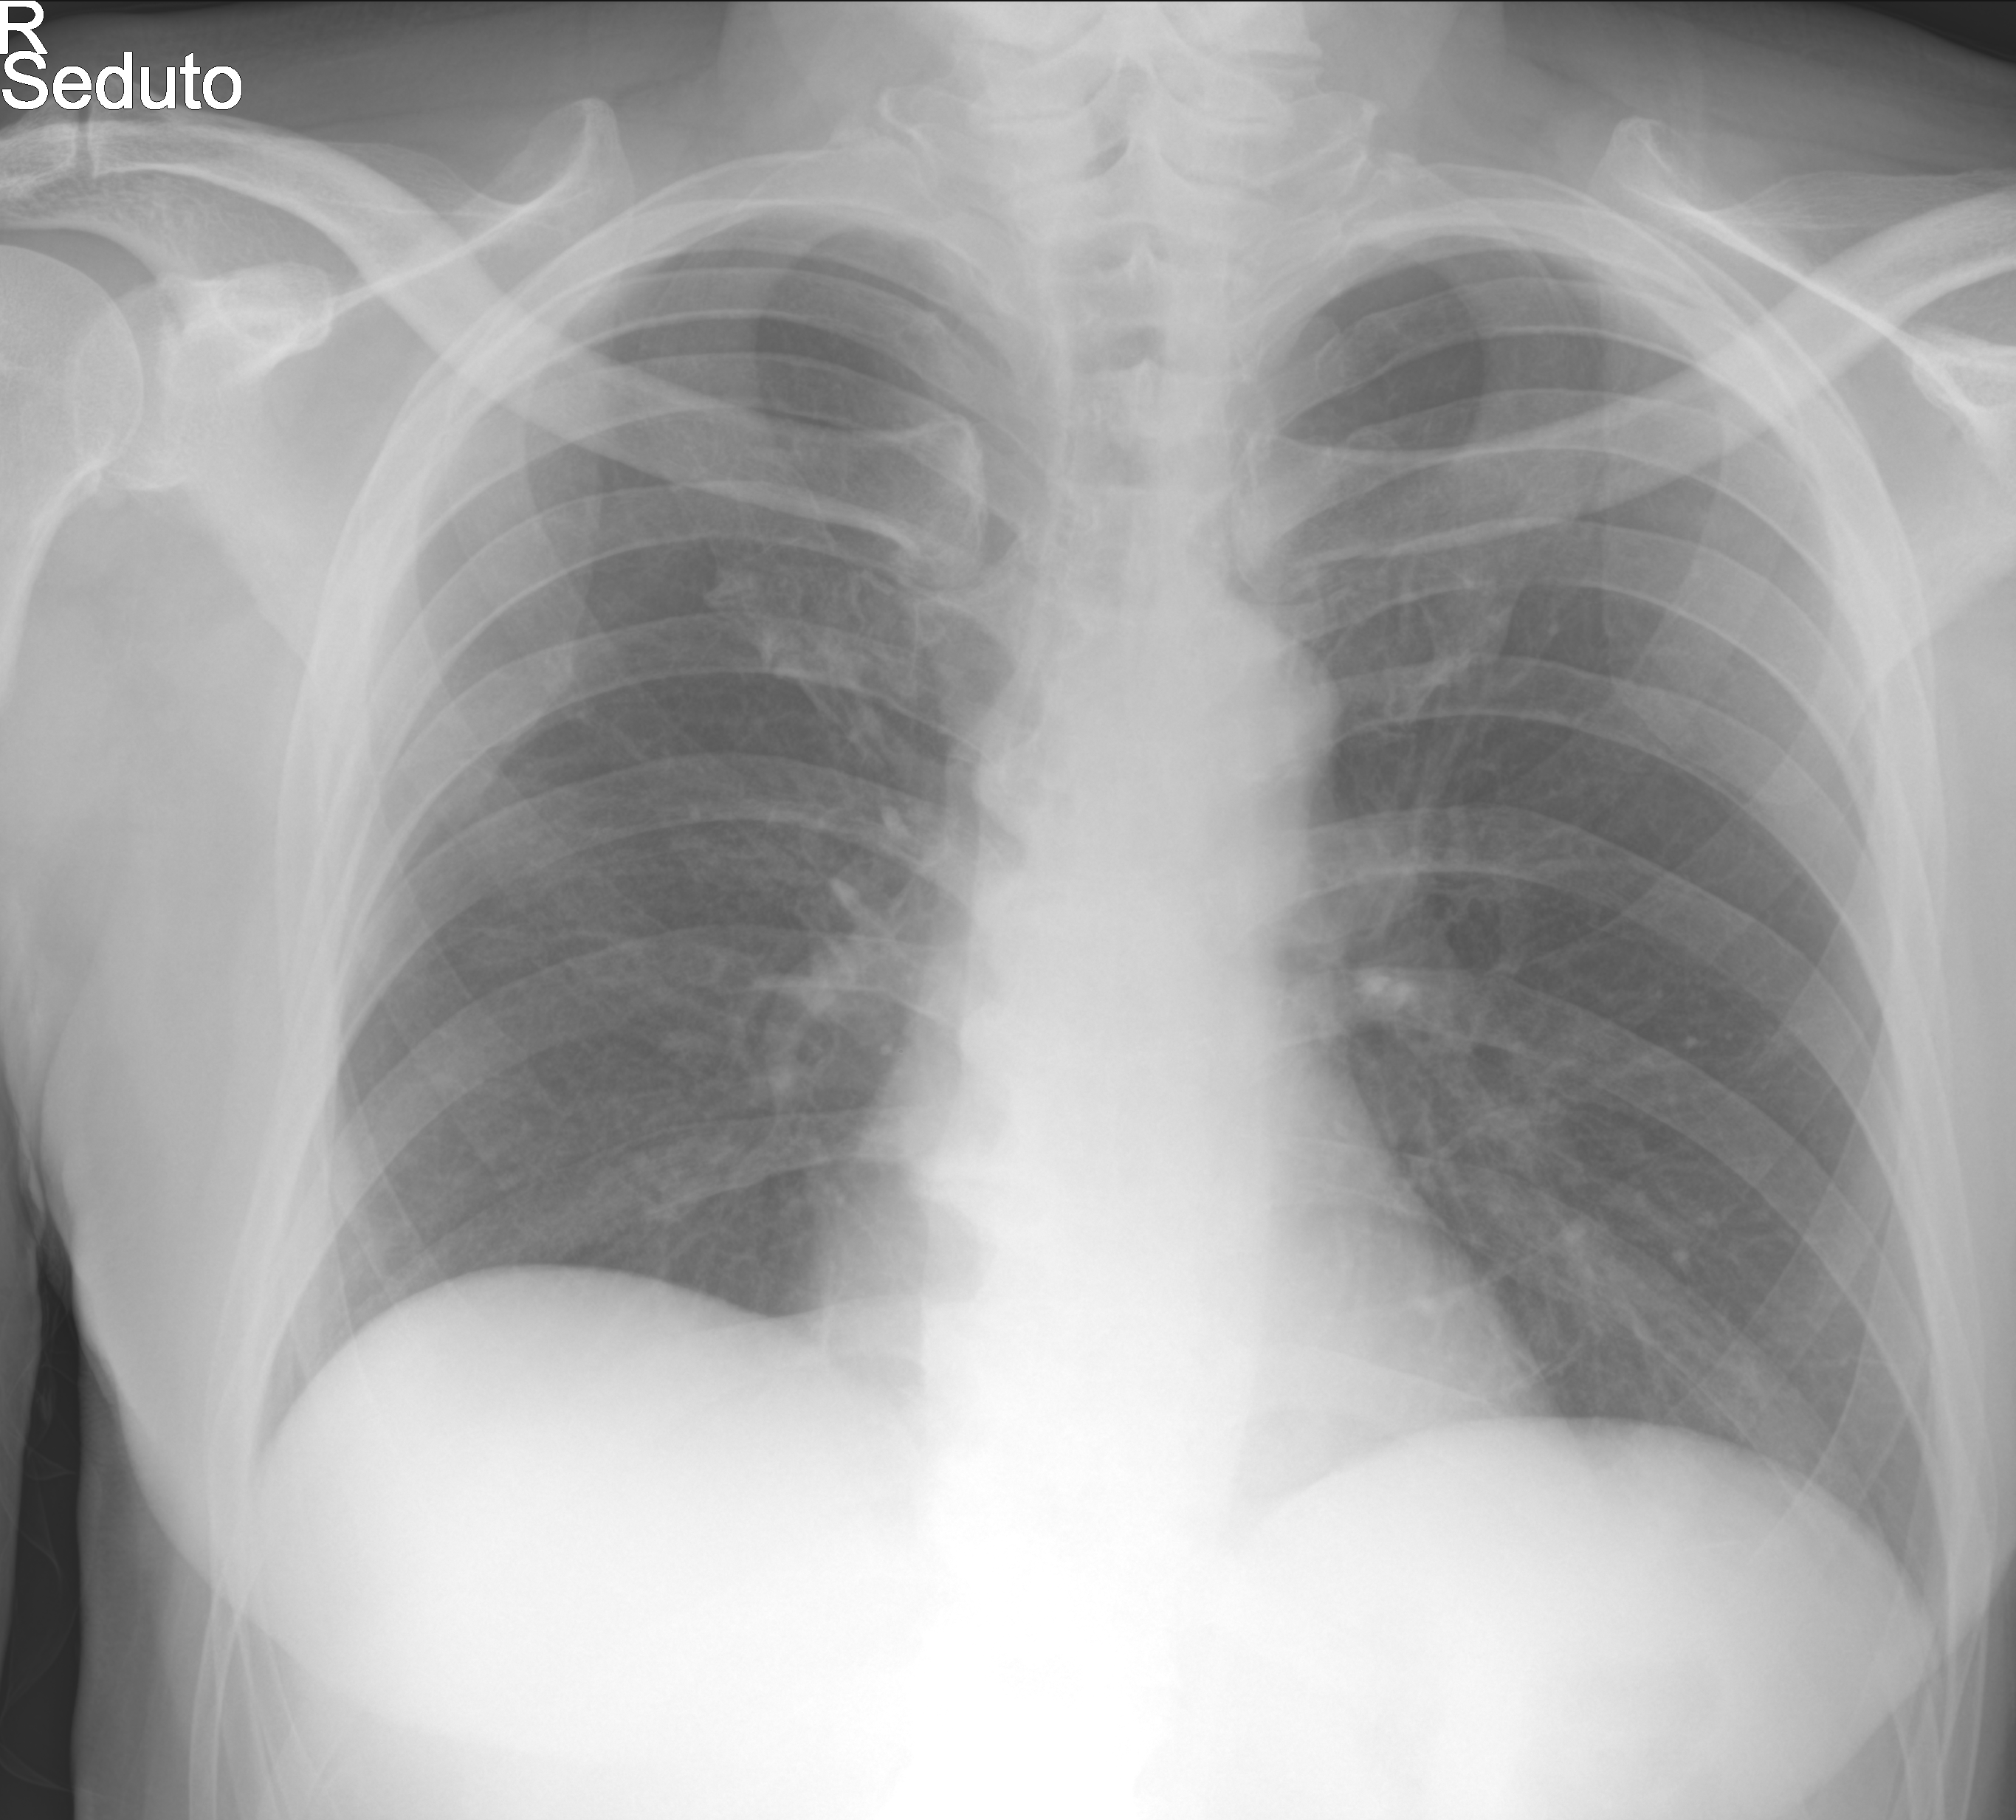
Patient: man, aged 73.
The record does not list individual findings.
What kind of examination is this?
Radiograph of the thorax, AP (anteroposterior) projection.
Laboratory testing of a nasopharyngeal swab was negative for SARS-CoV-2.